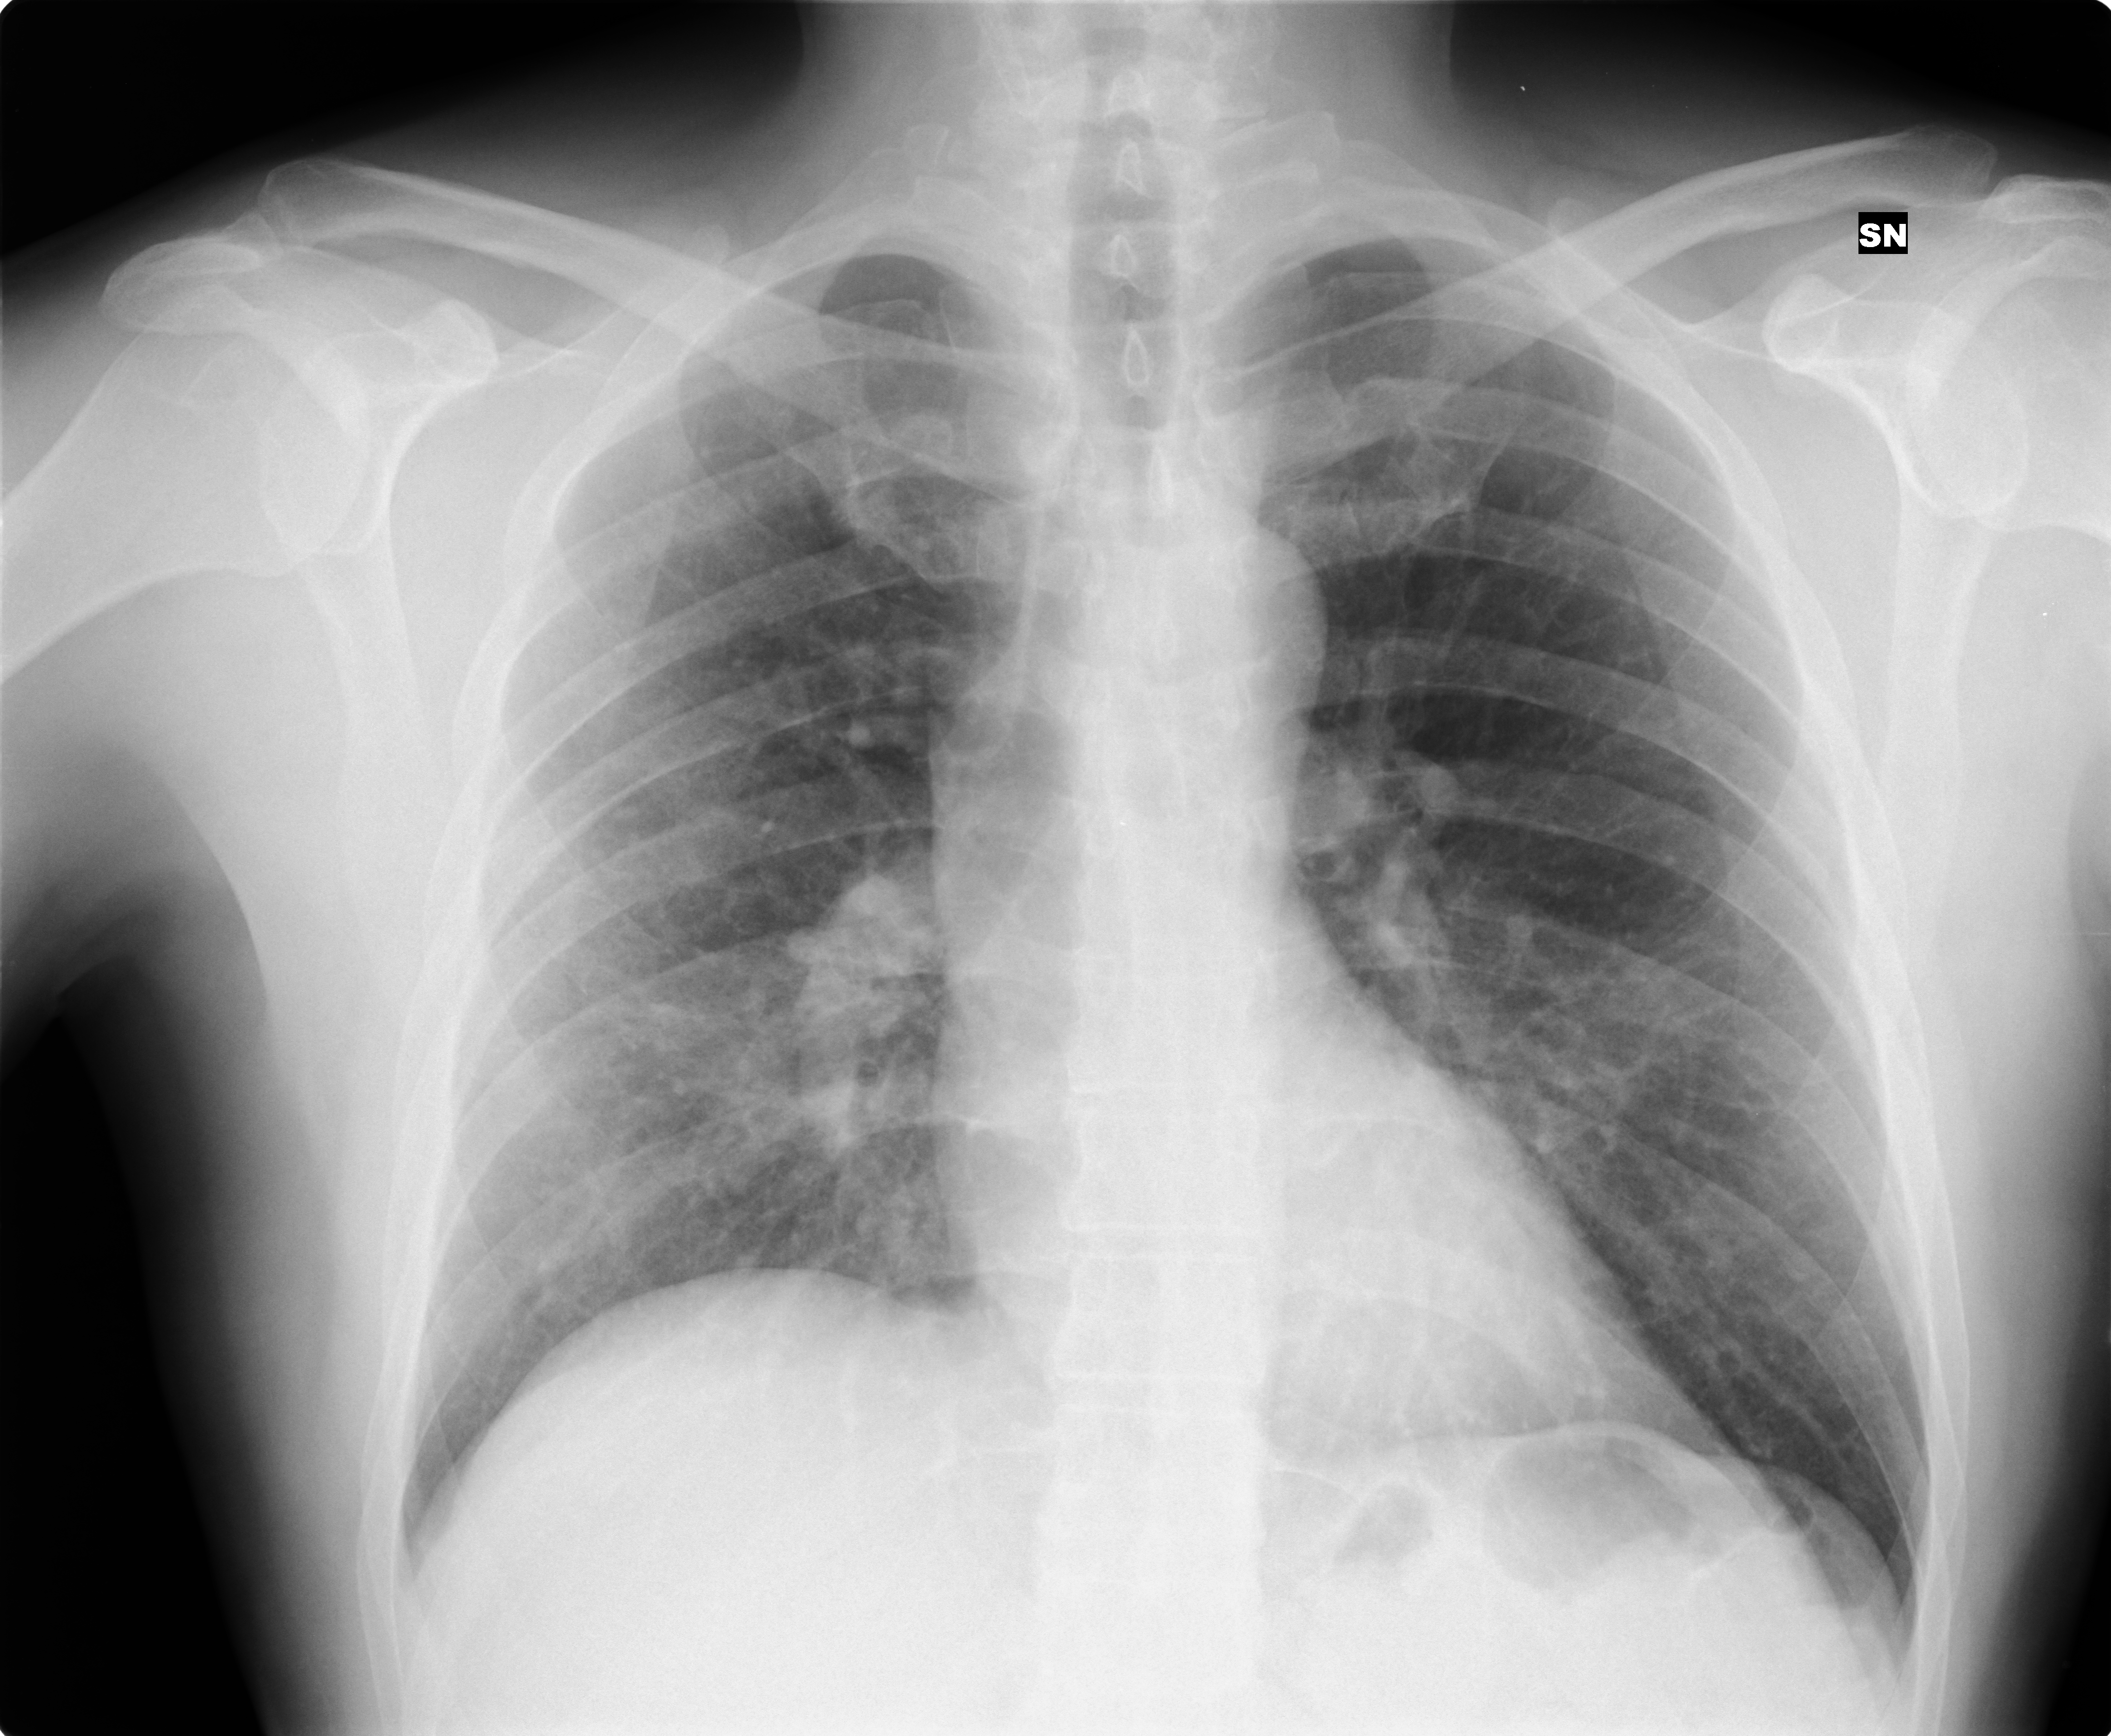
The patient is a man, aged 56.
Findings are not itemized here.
Chest X-ray.
The patient tested positive for COVID-19 on a nasopharyngeal swab.
The radiologists saw no apparent lung abnormality.